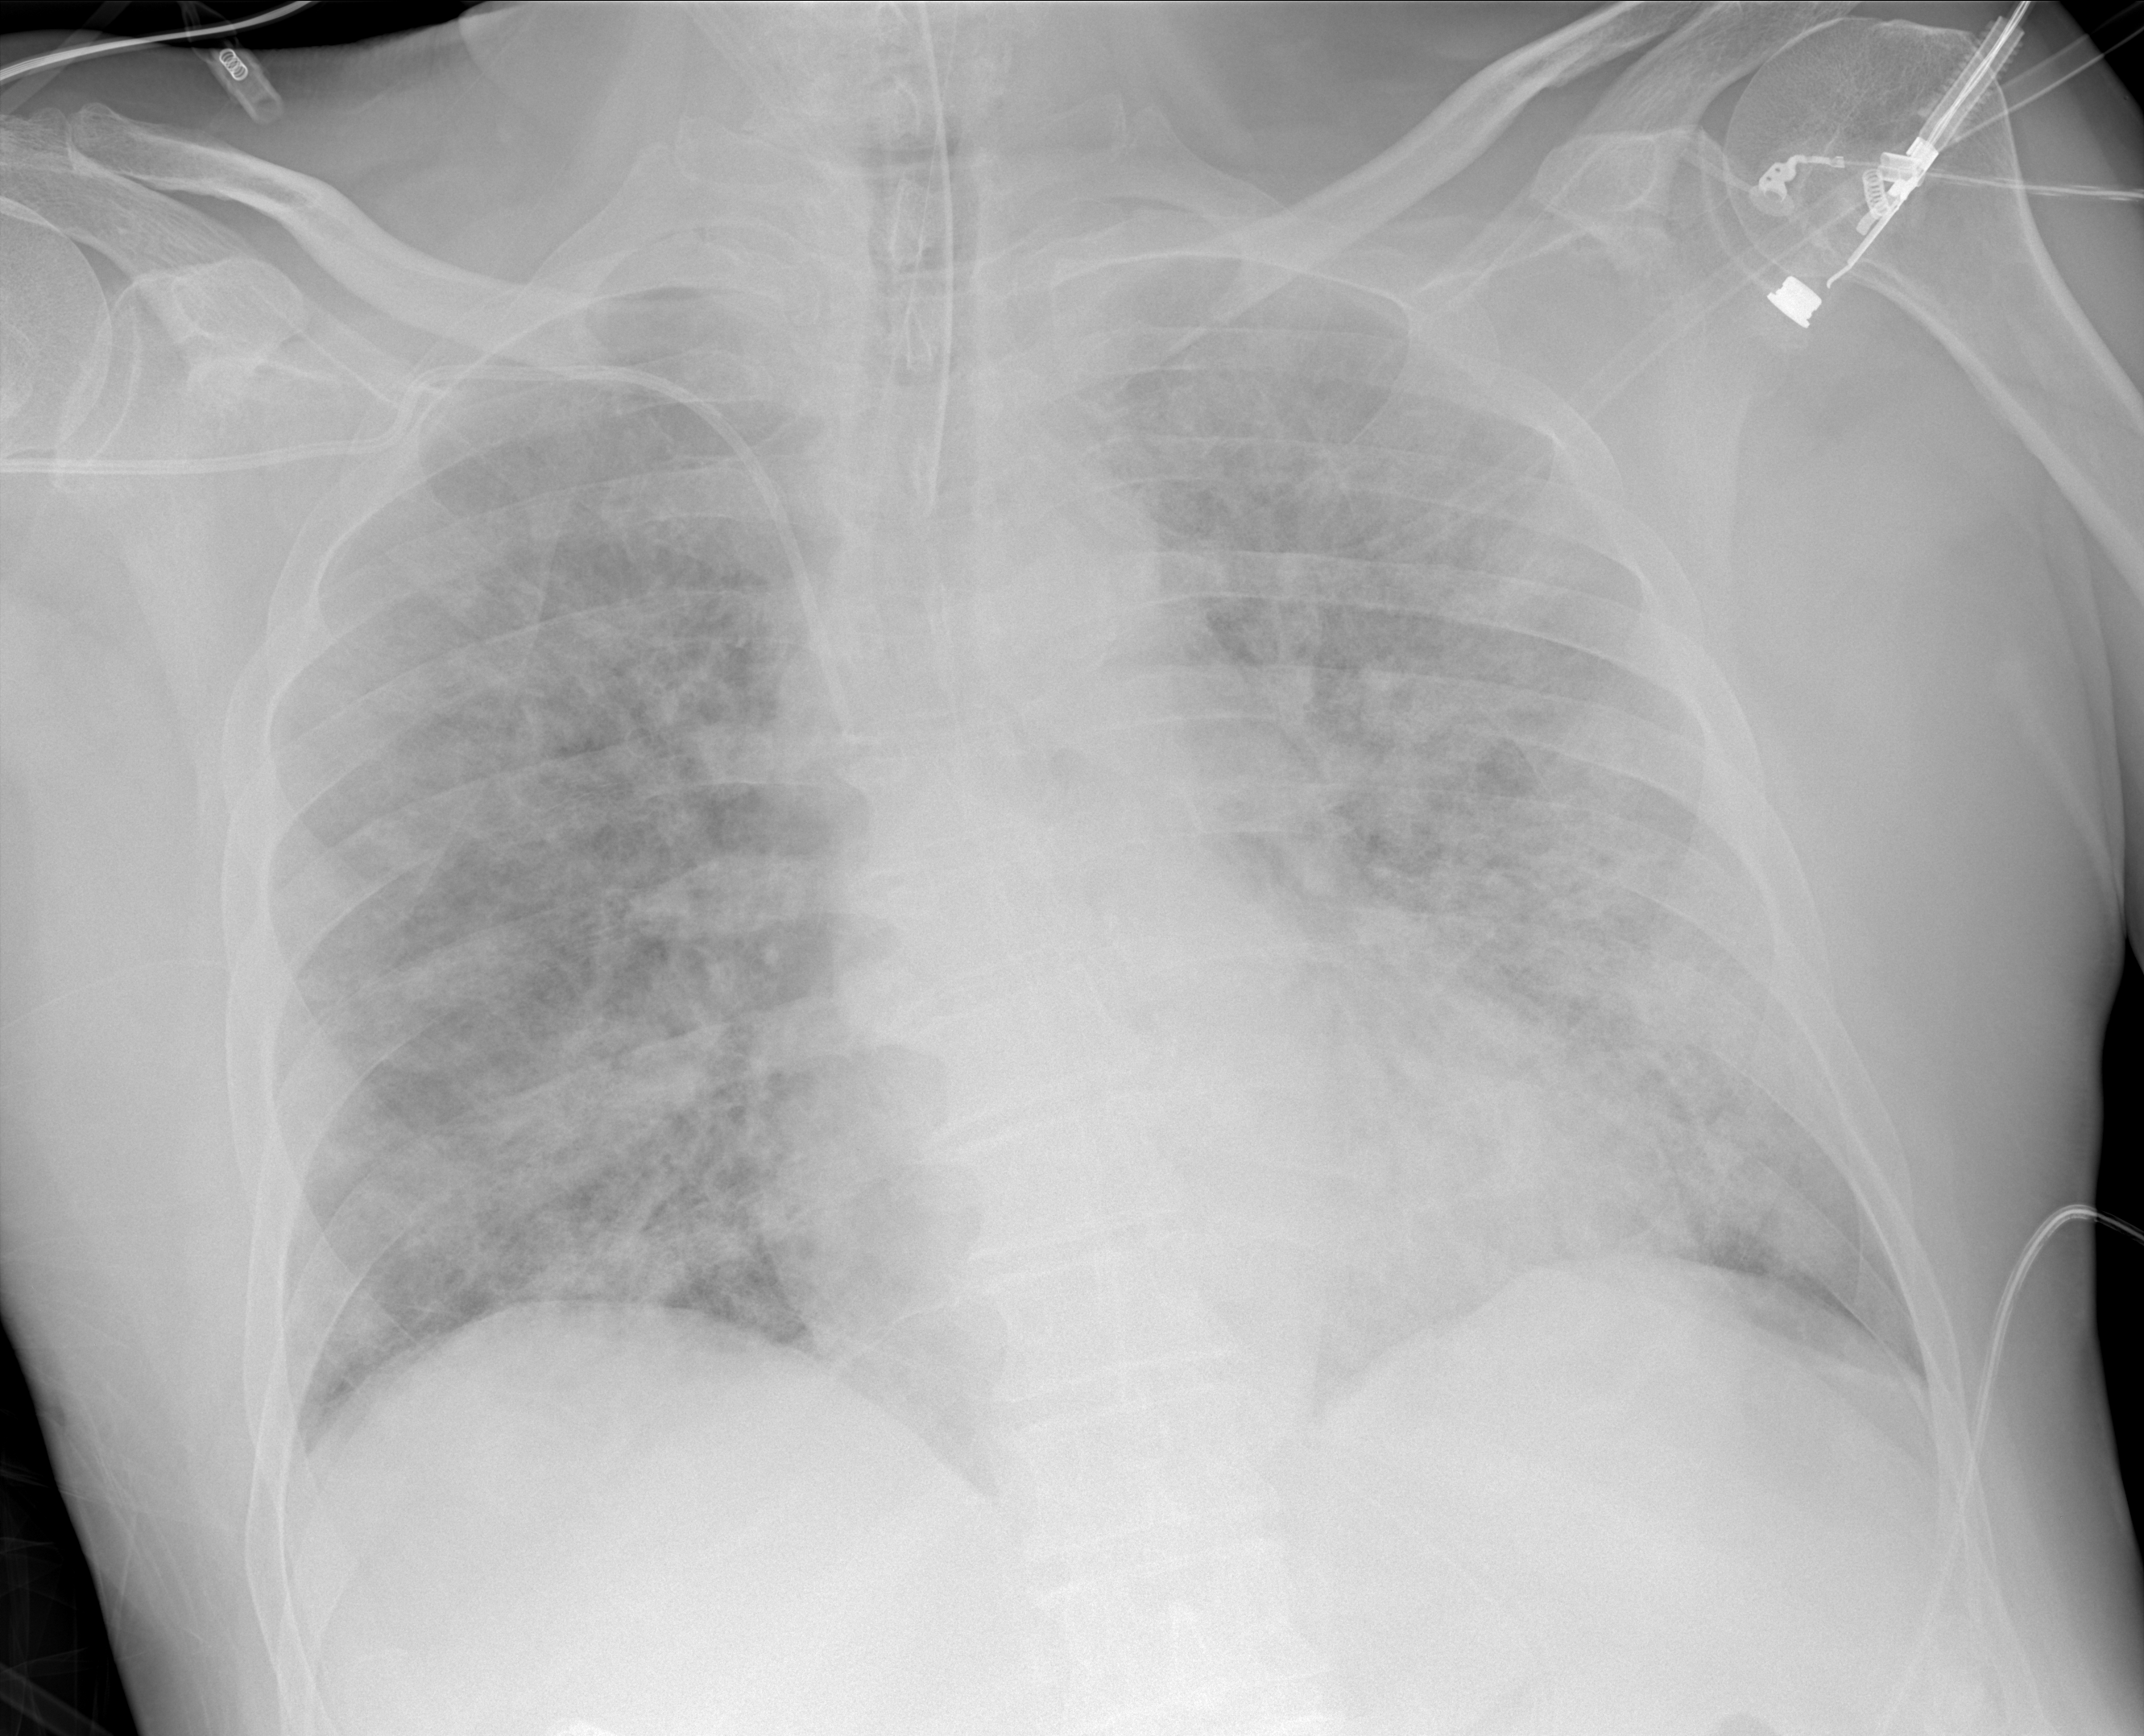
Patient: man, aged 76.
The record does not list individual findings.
Radiograph of the thorax, AP (anteroposterior) projection.
COVID-19 swab result:
Positive (virus detected).
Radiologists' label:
Abnormal finding present.